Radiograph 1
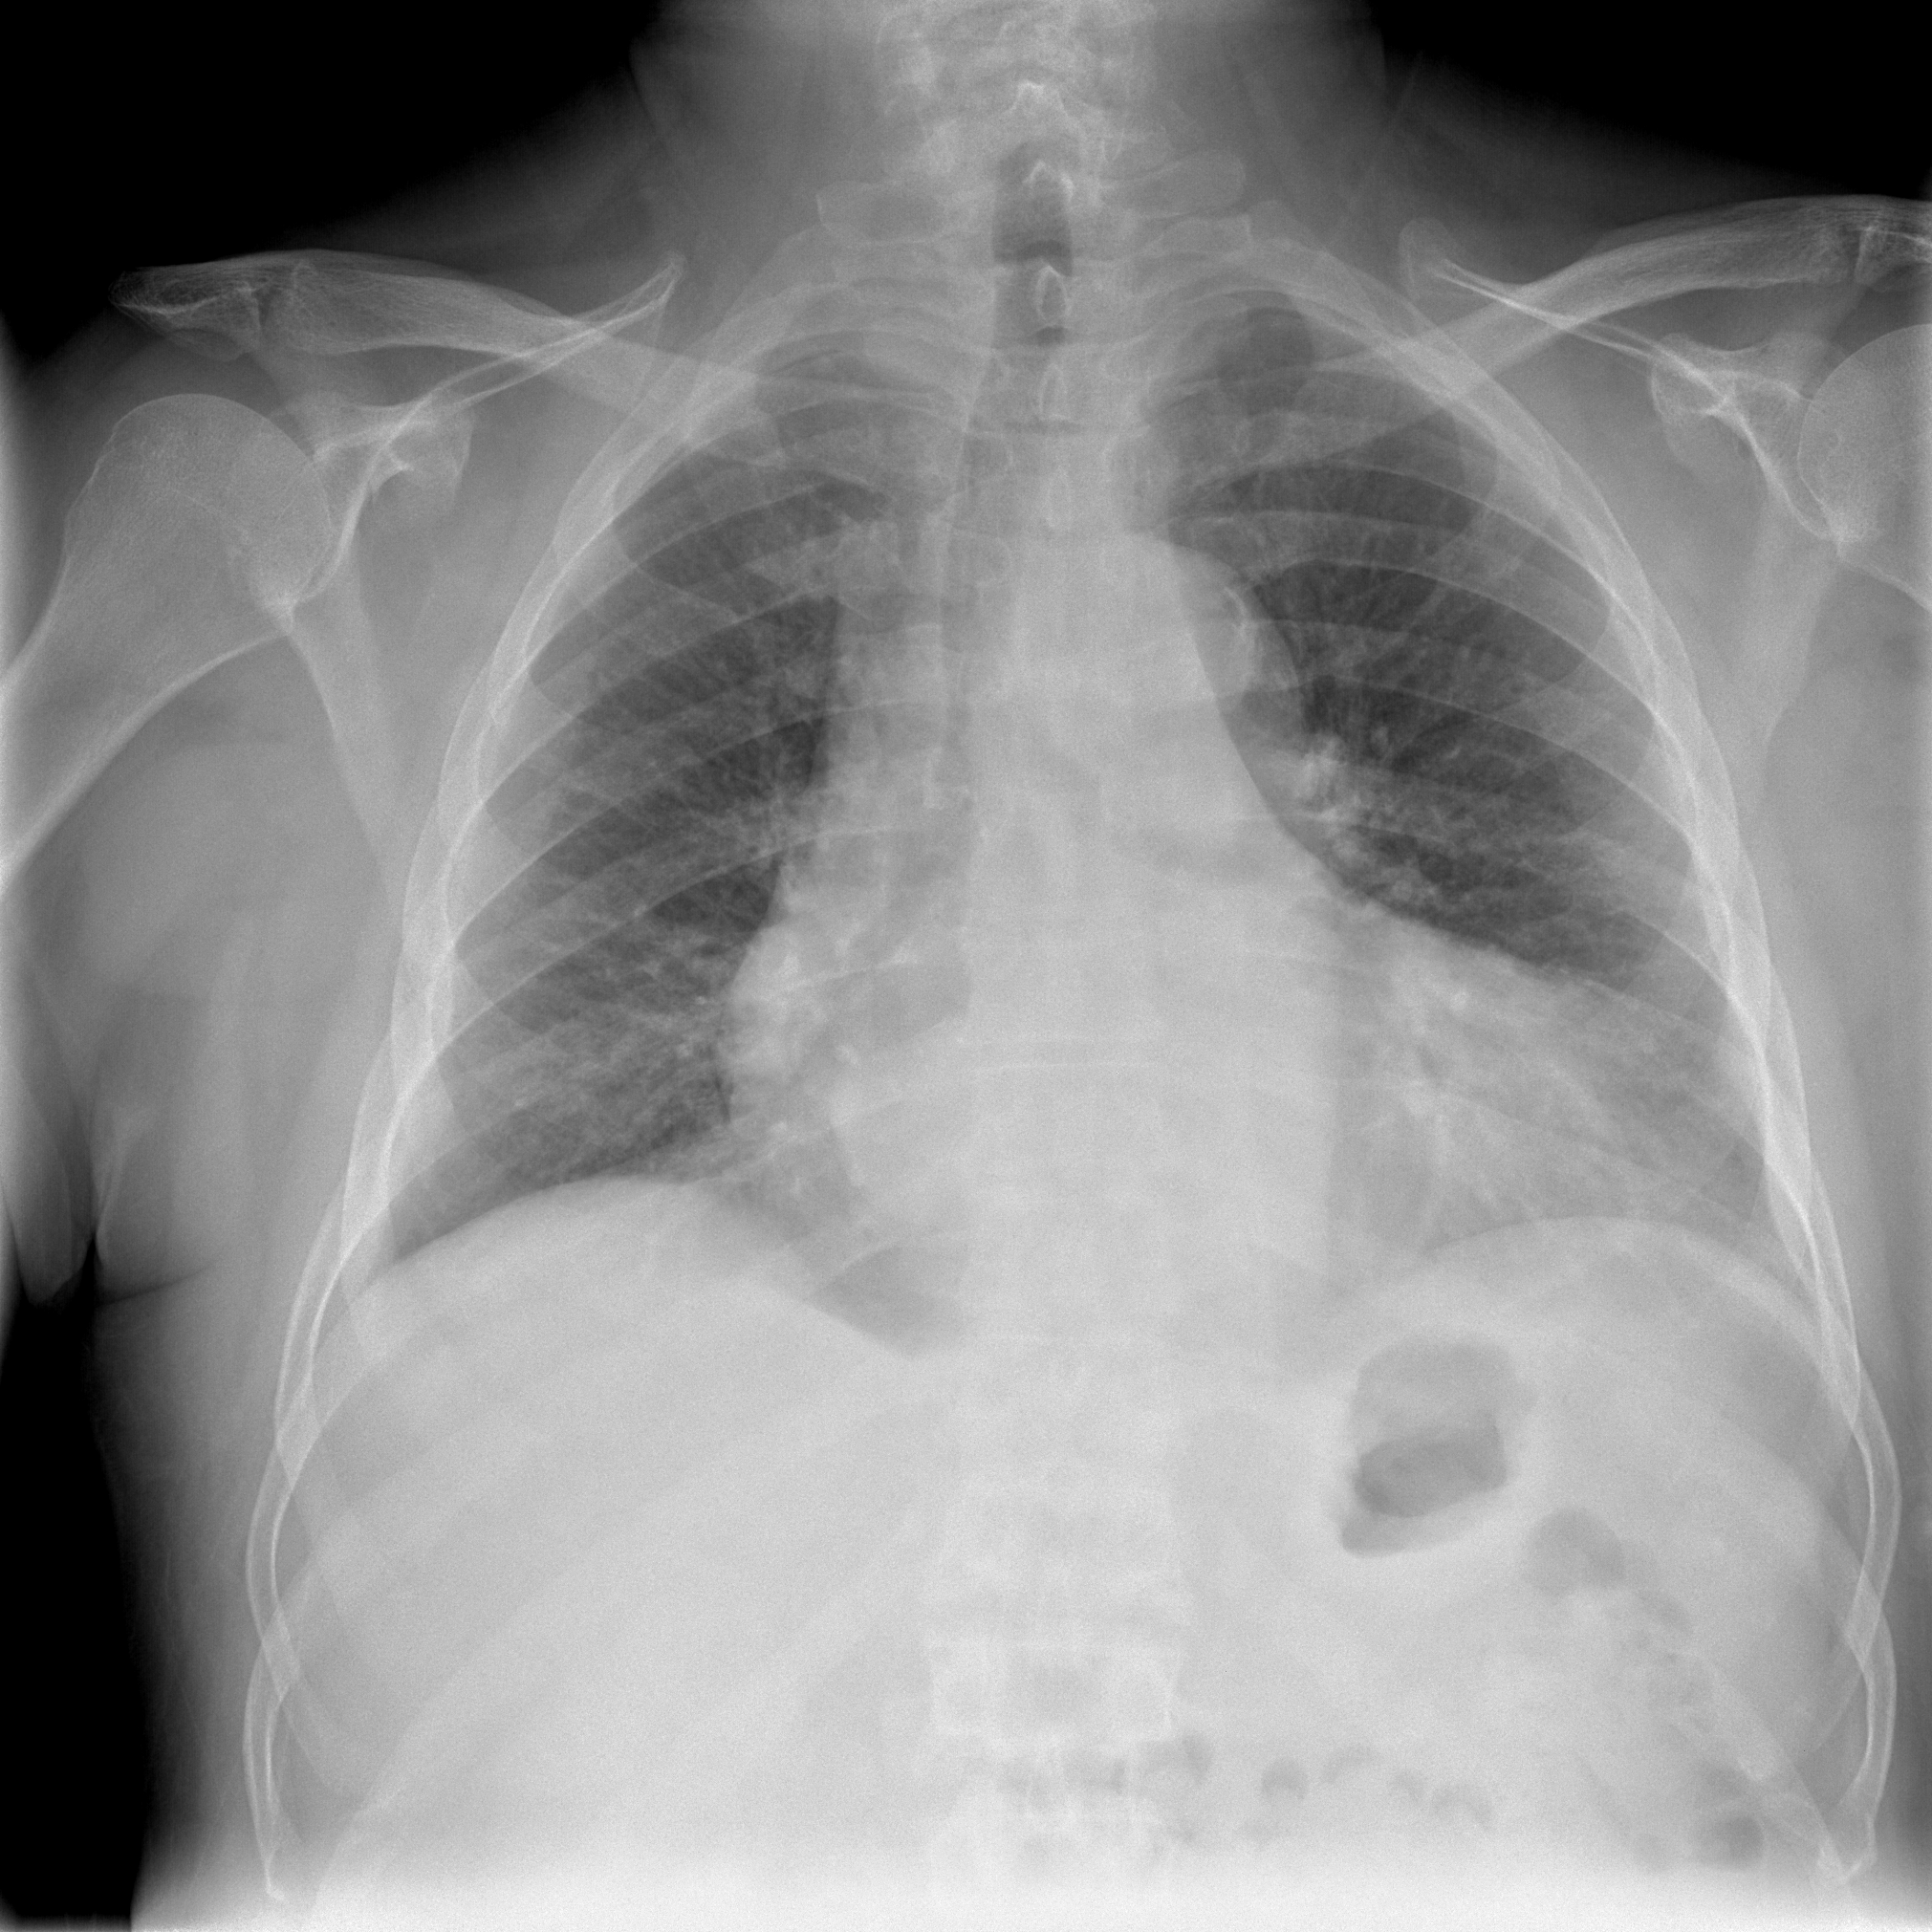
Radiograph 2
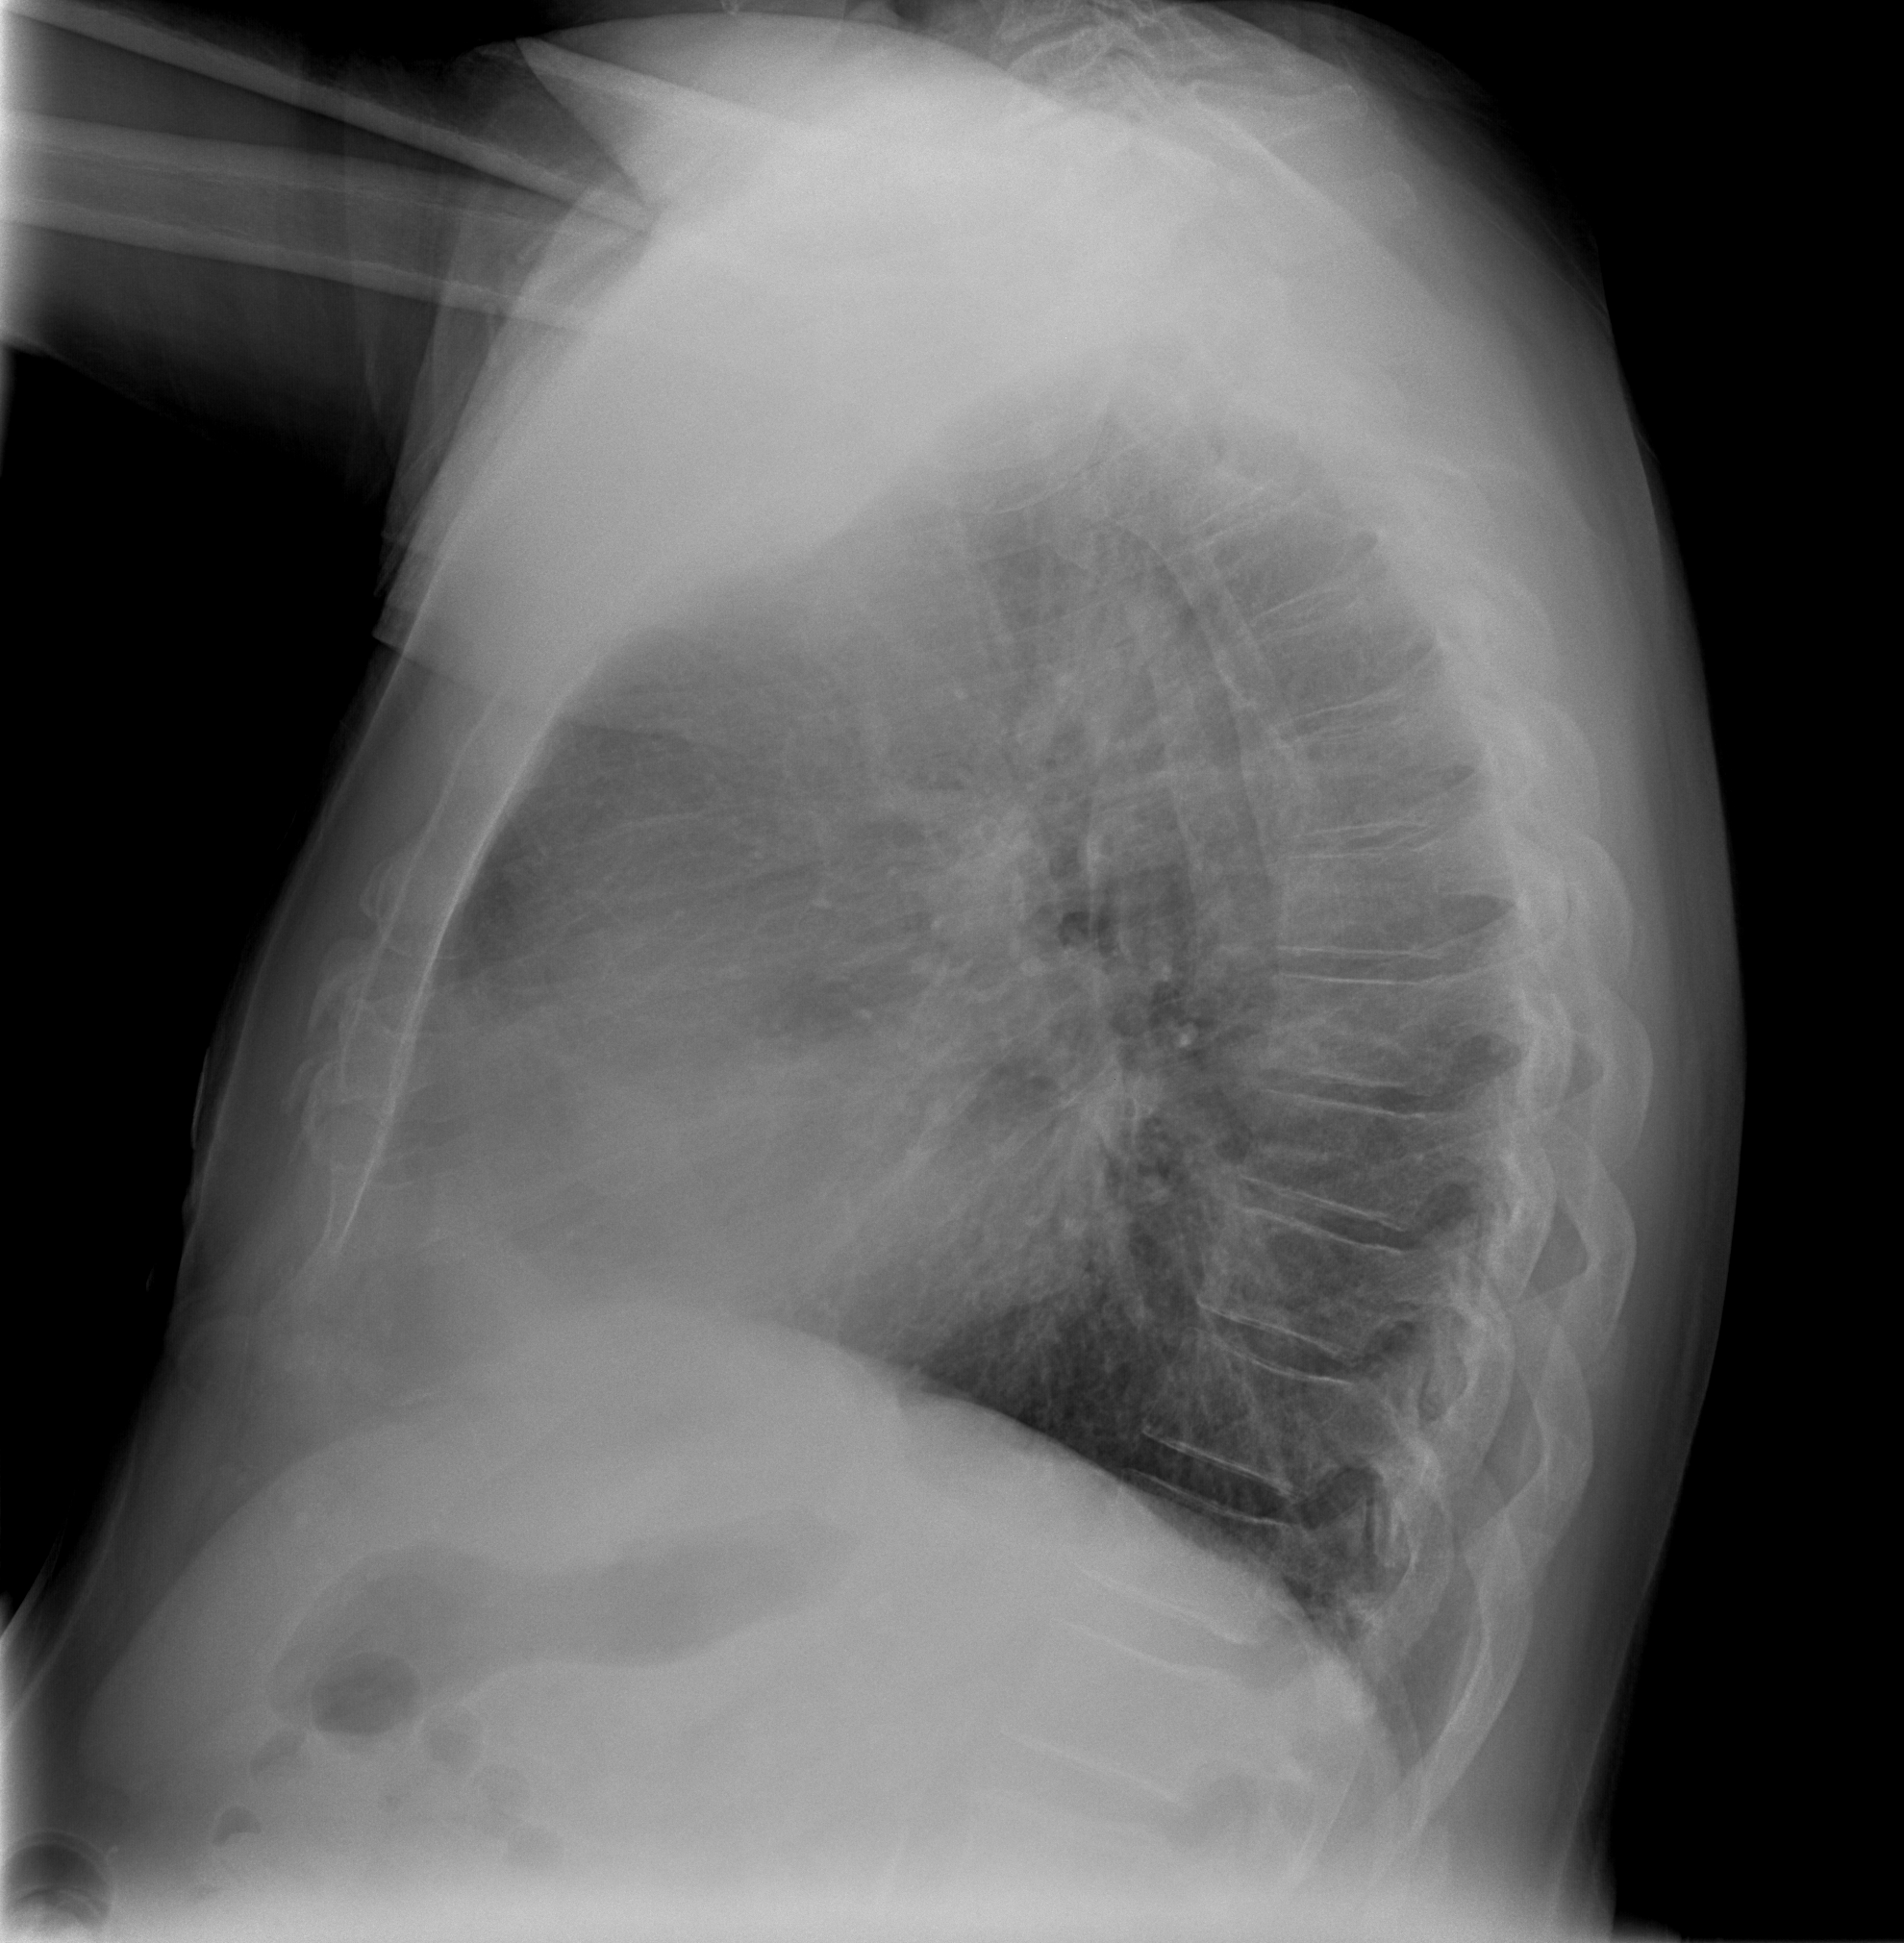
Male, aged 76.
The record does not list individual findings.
Examination: chest radiography. Views: PA (Radiograph 1), lateral (Radiograph 2).
SARS-CoV-2 swab:
Positive.
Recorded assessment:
Radiological finding recorded.